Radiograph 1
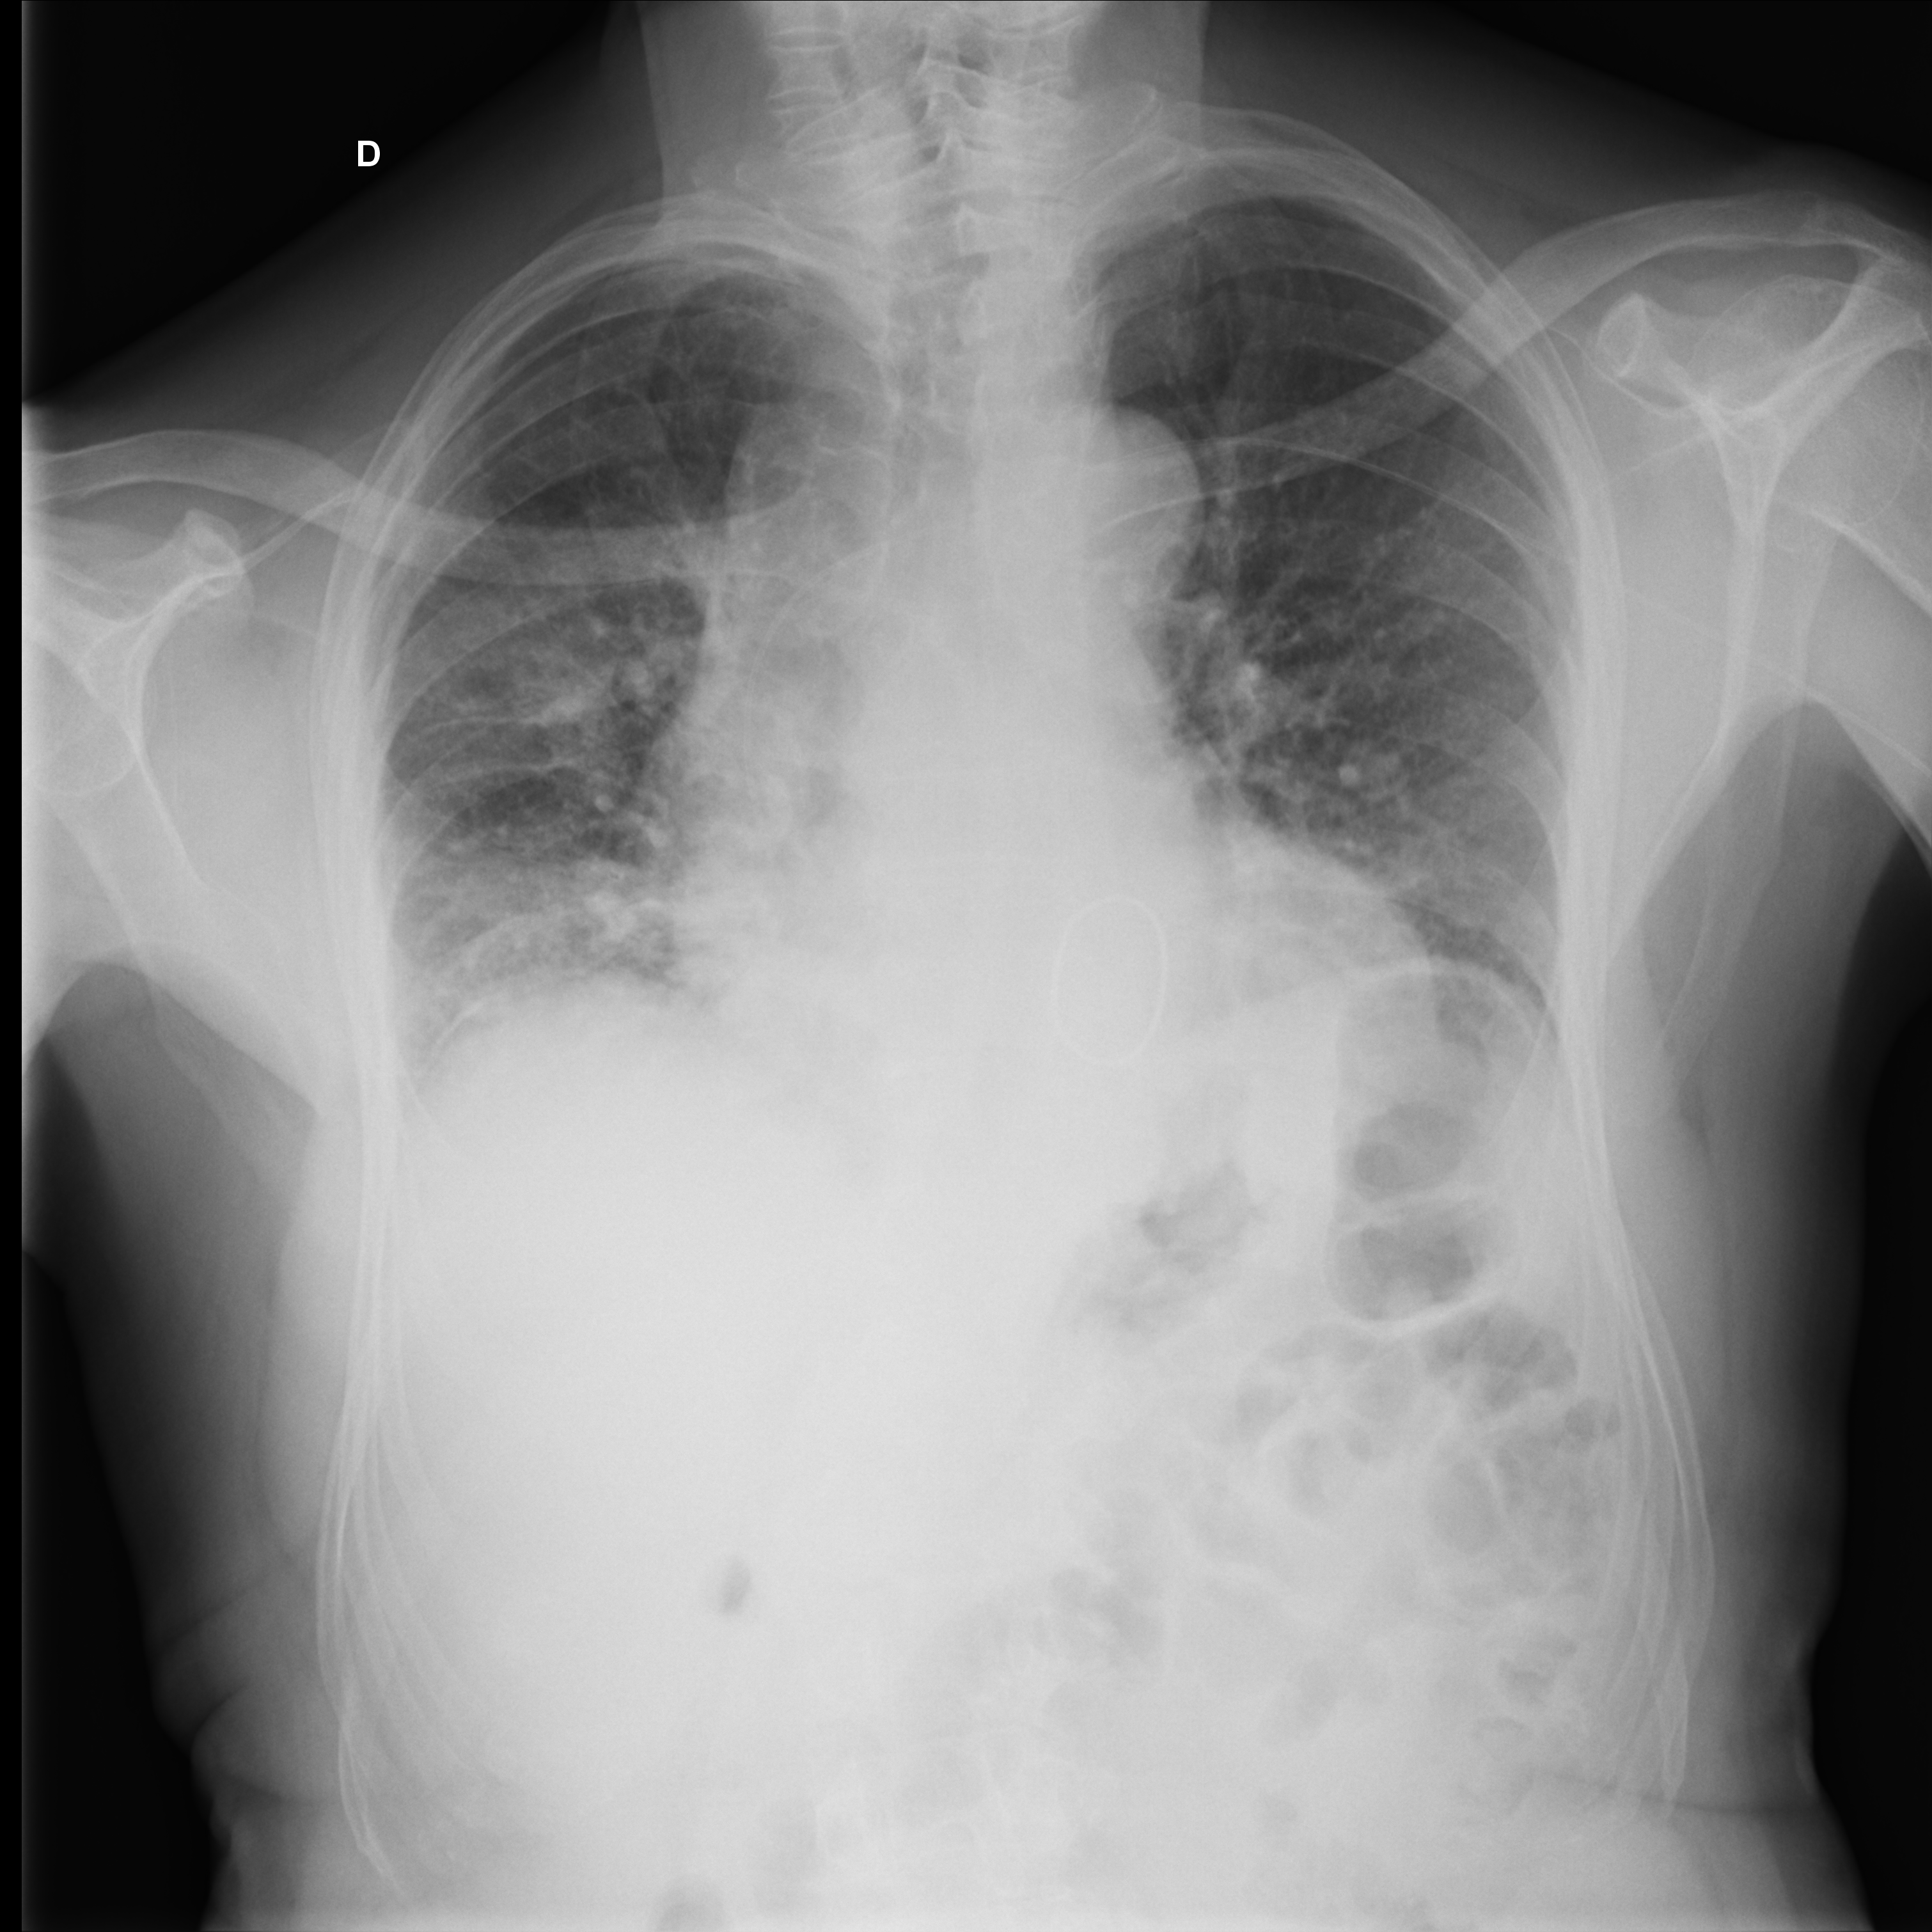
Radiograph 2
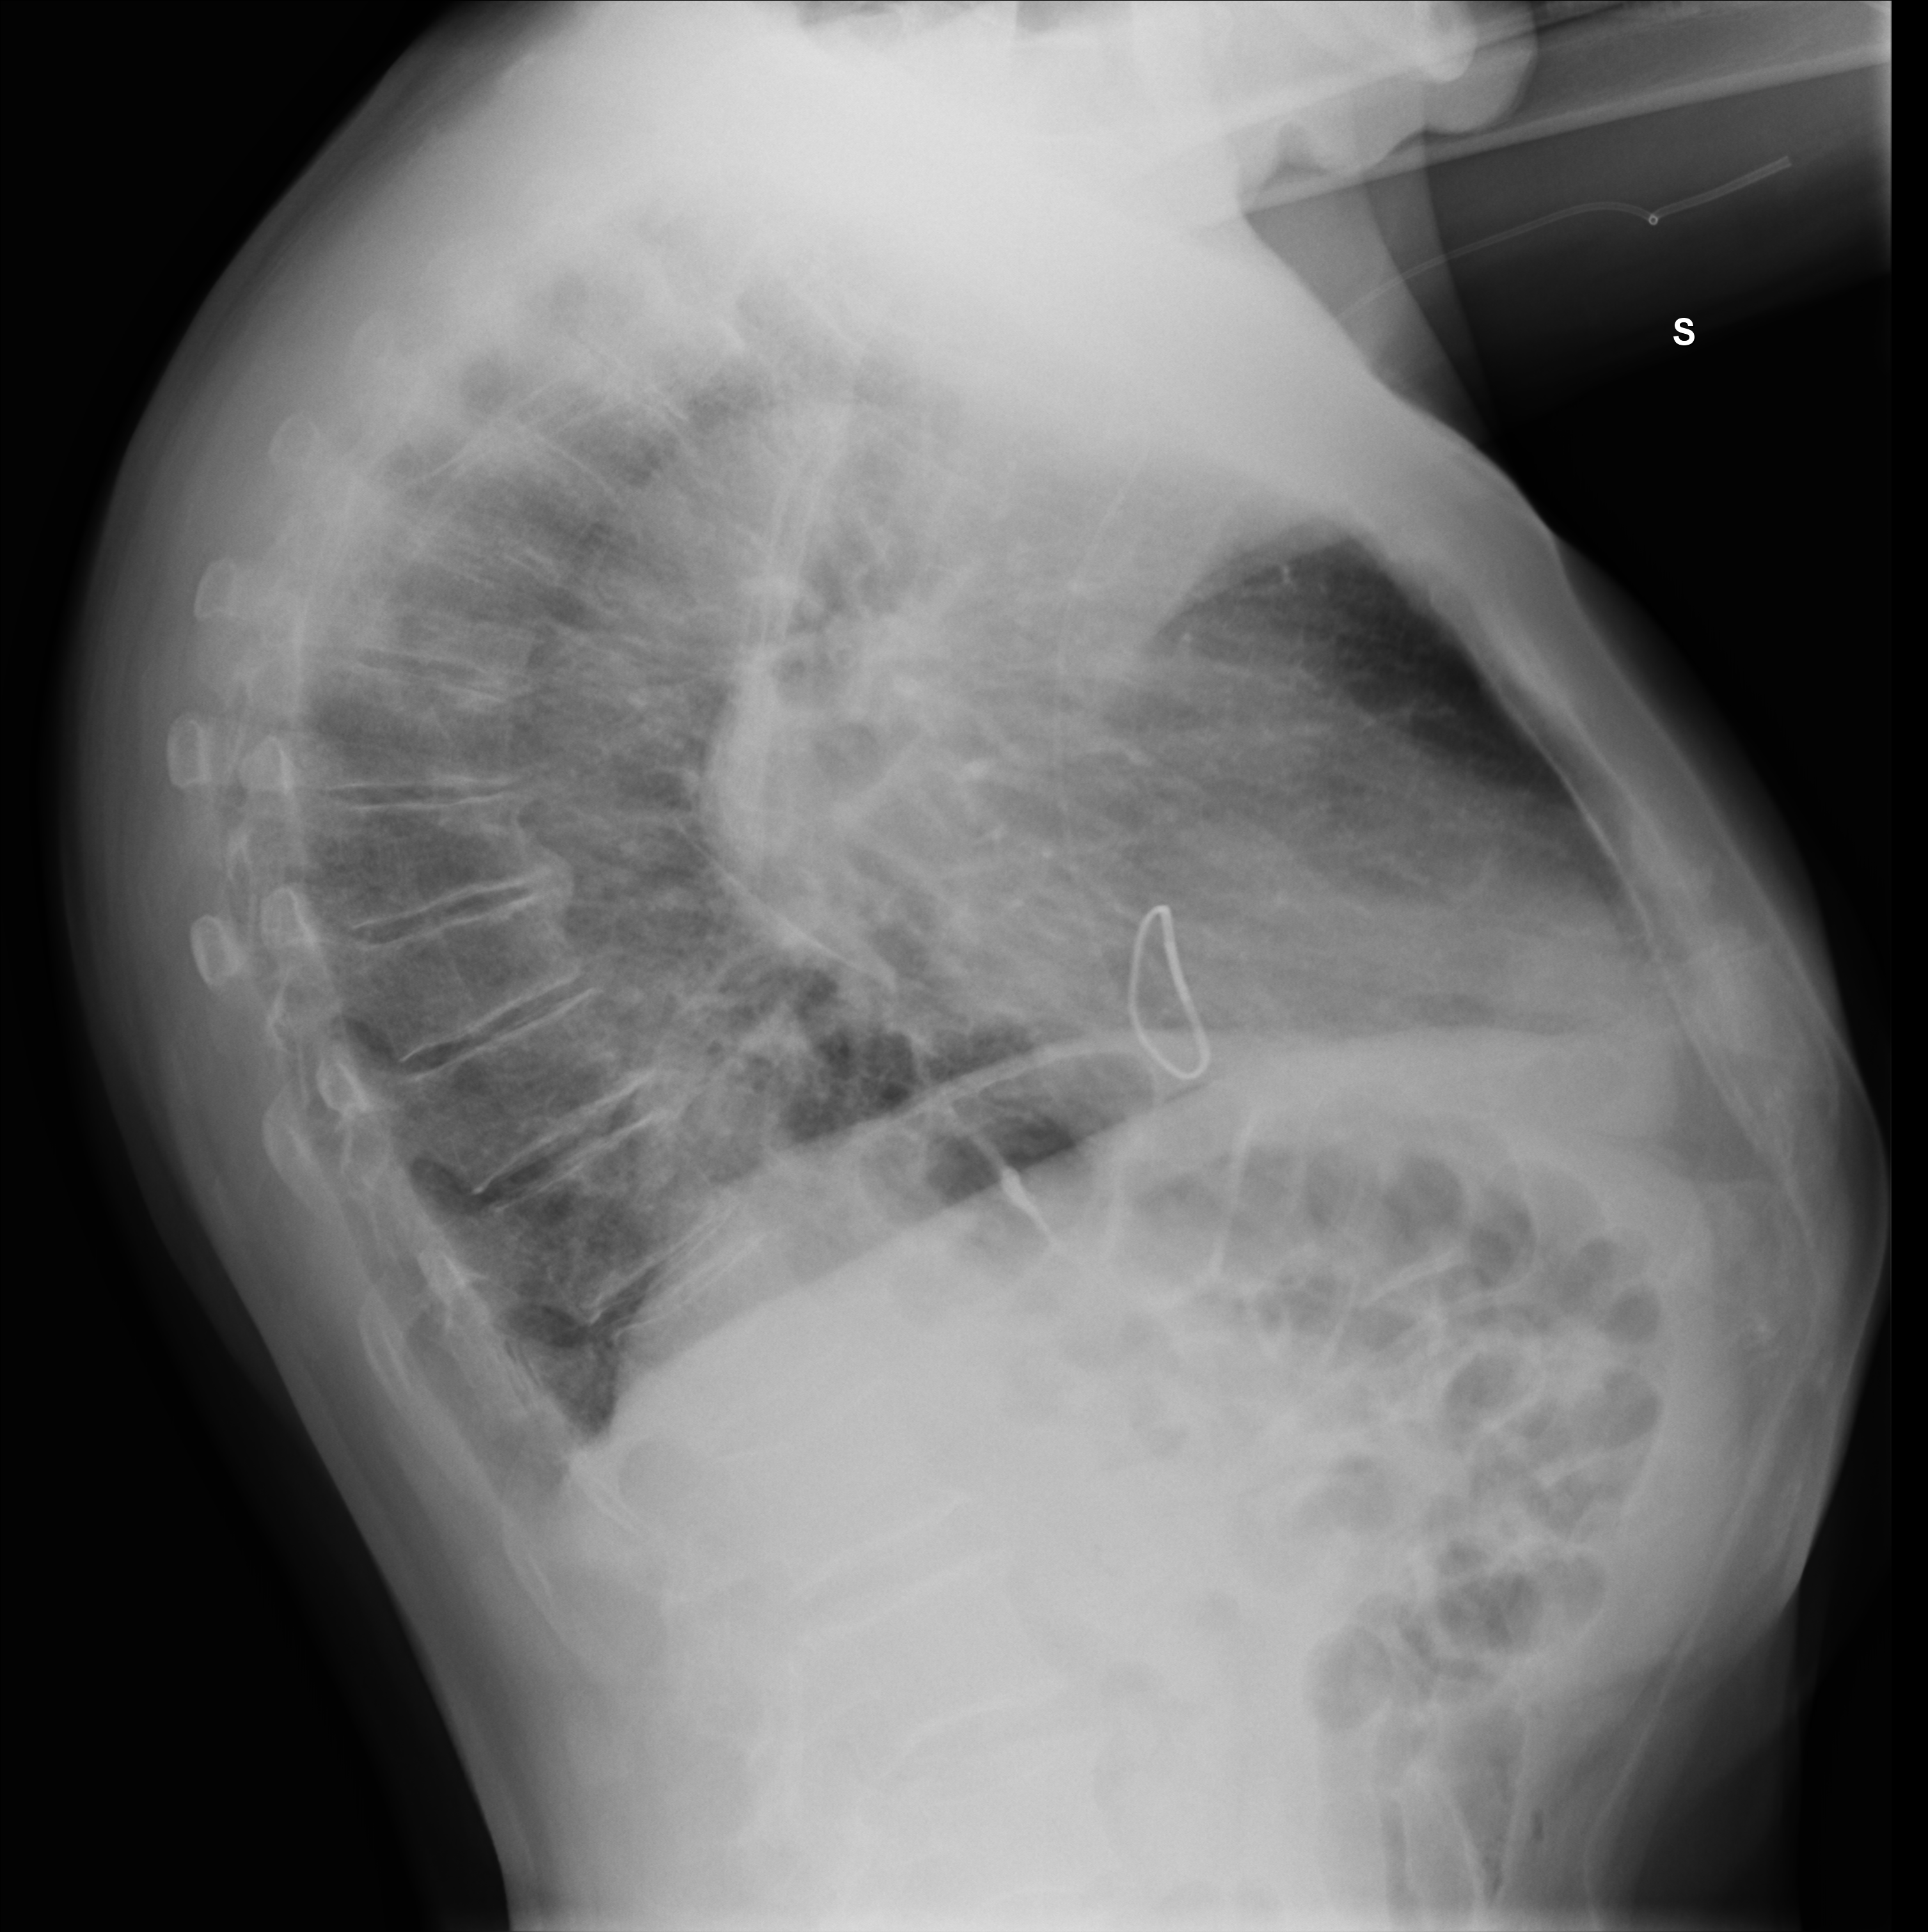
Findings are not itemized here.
Two chest films of the same patient: lateral (Radiograph 2).
A nasopharyngeal swab did not detect SARS-CoV-2 in this patient.
A radiological abnormality was recorded.